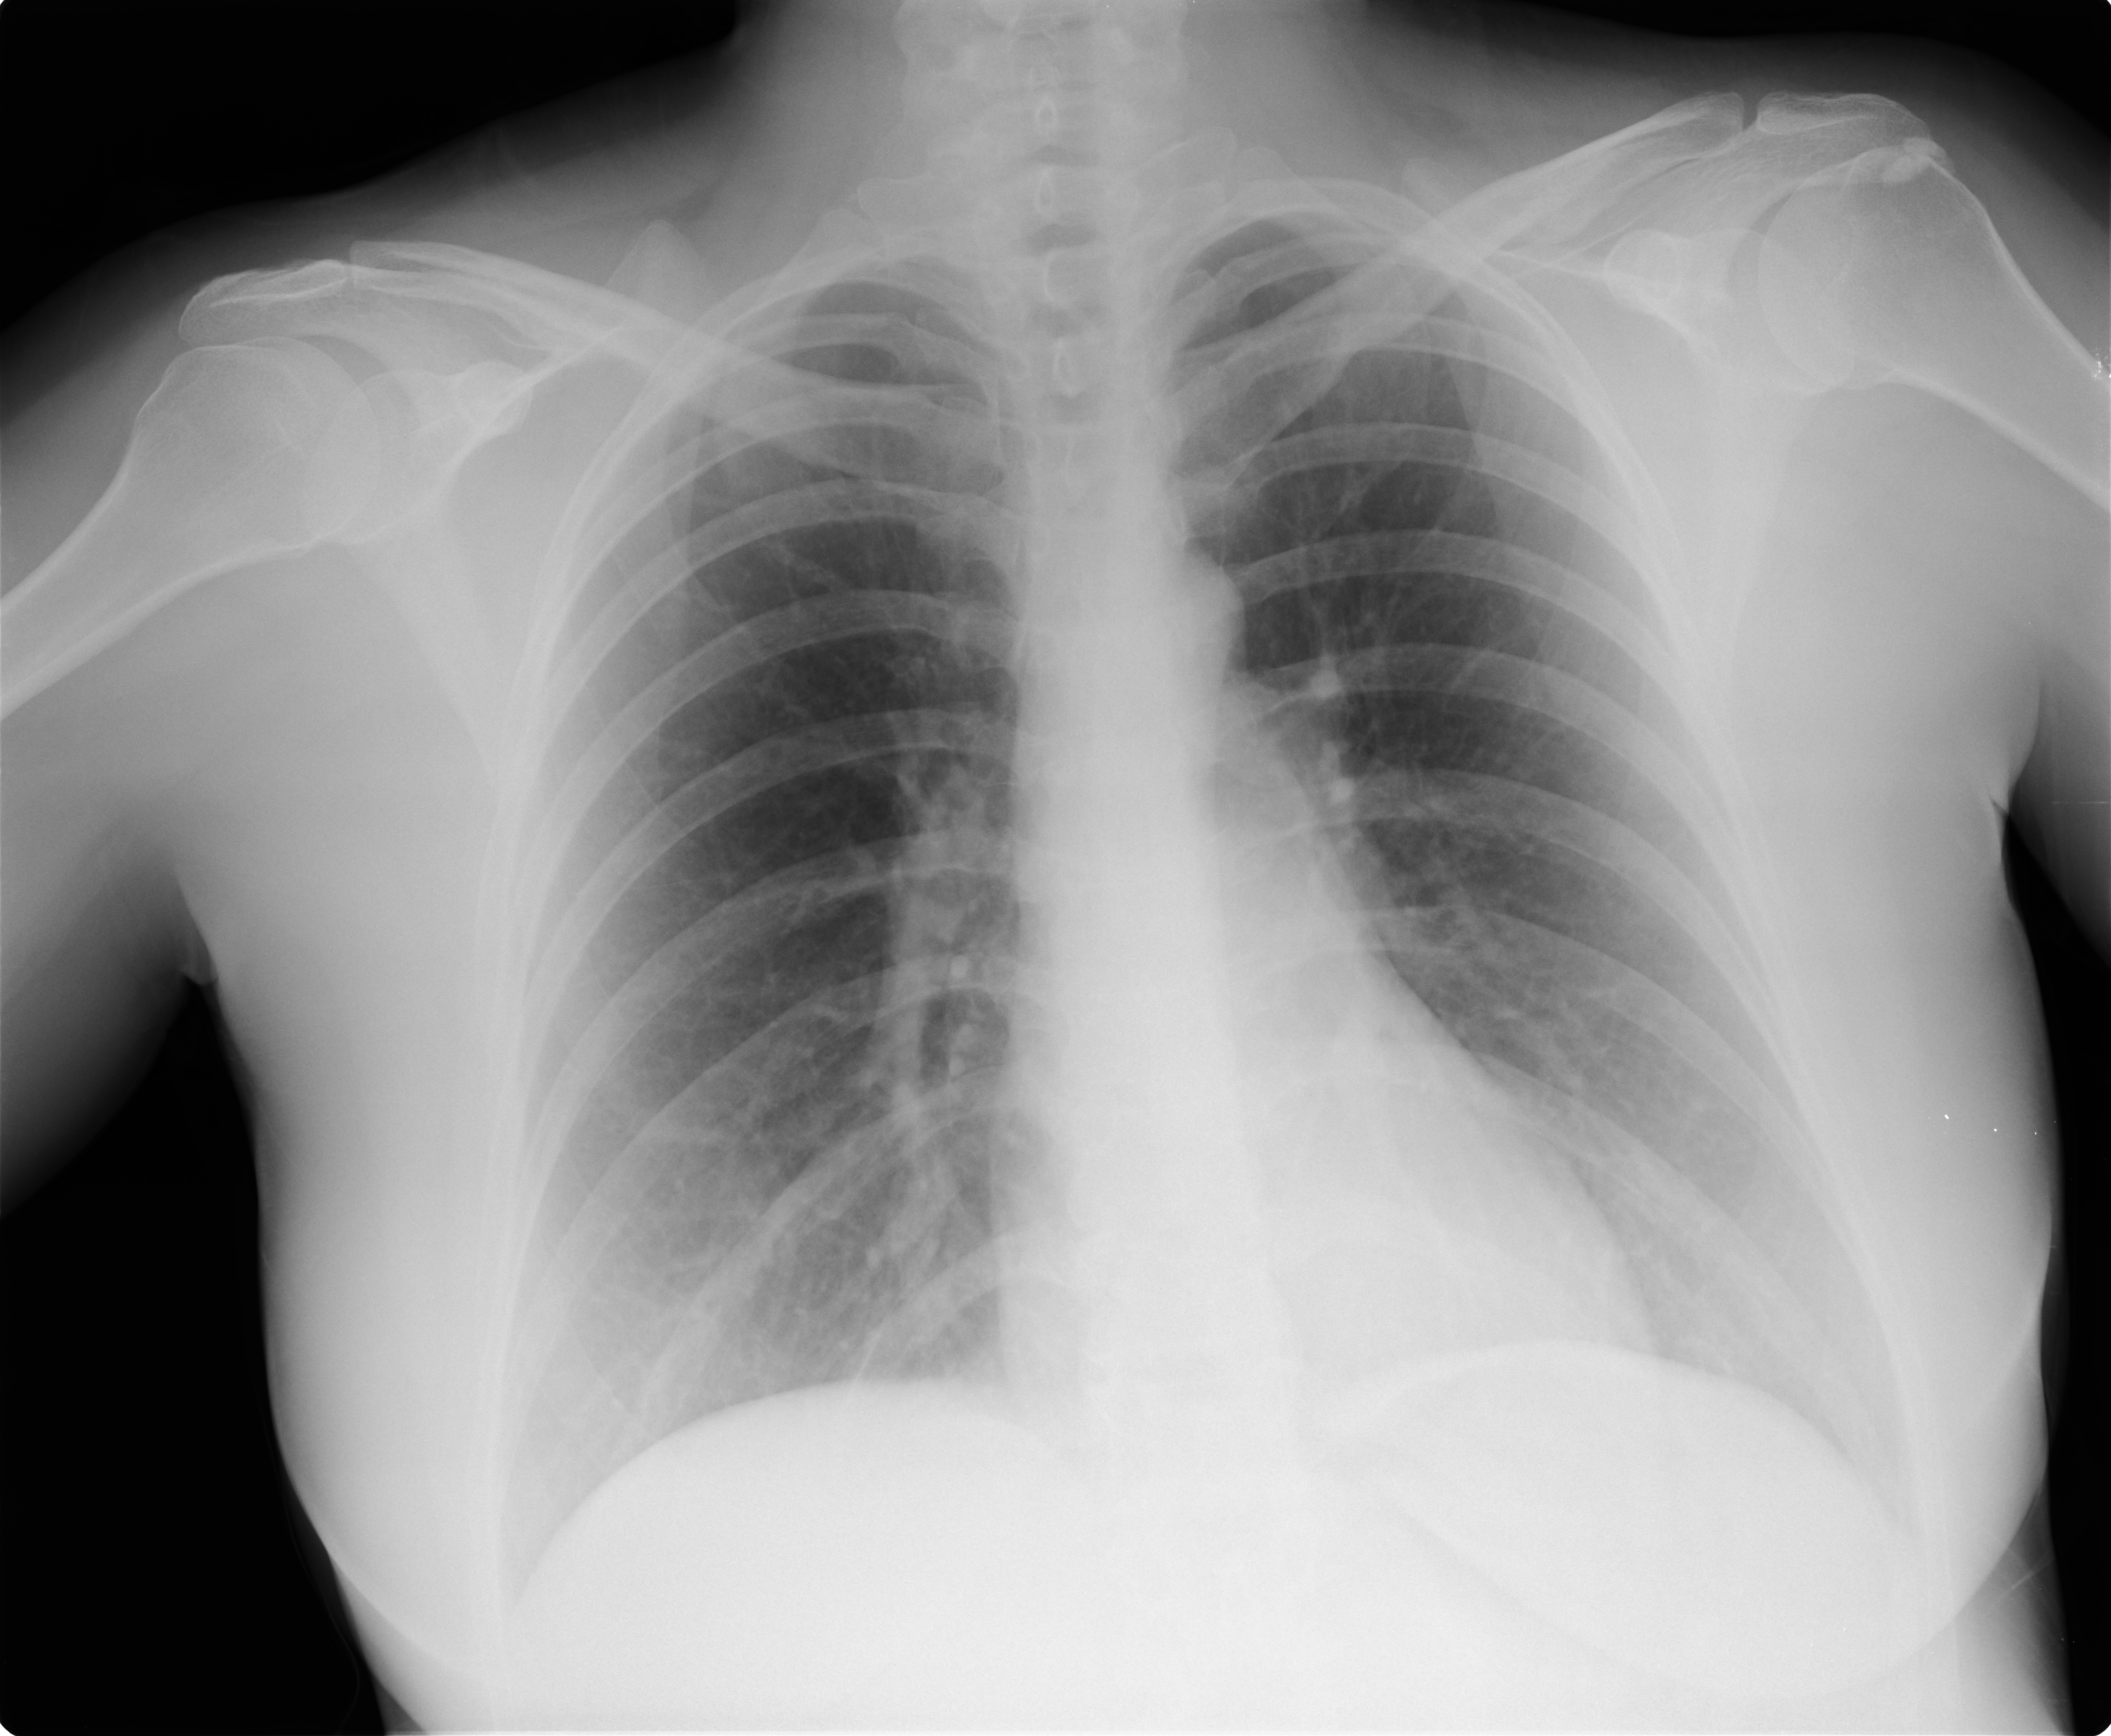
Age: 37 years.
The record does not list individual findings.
{"study": "chest radiograph", "patient_sex": "female", "radiologist_label": "no apparent lung finding recorded", "sars_cov_2_swab": "positive (virus detected)"}